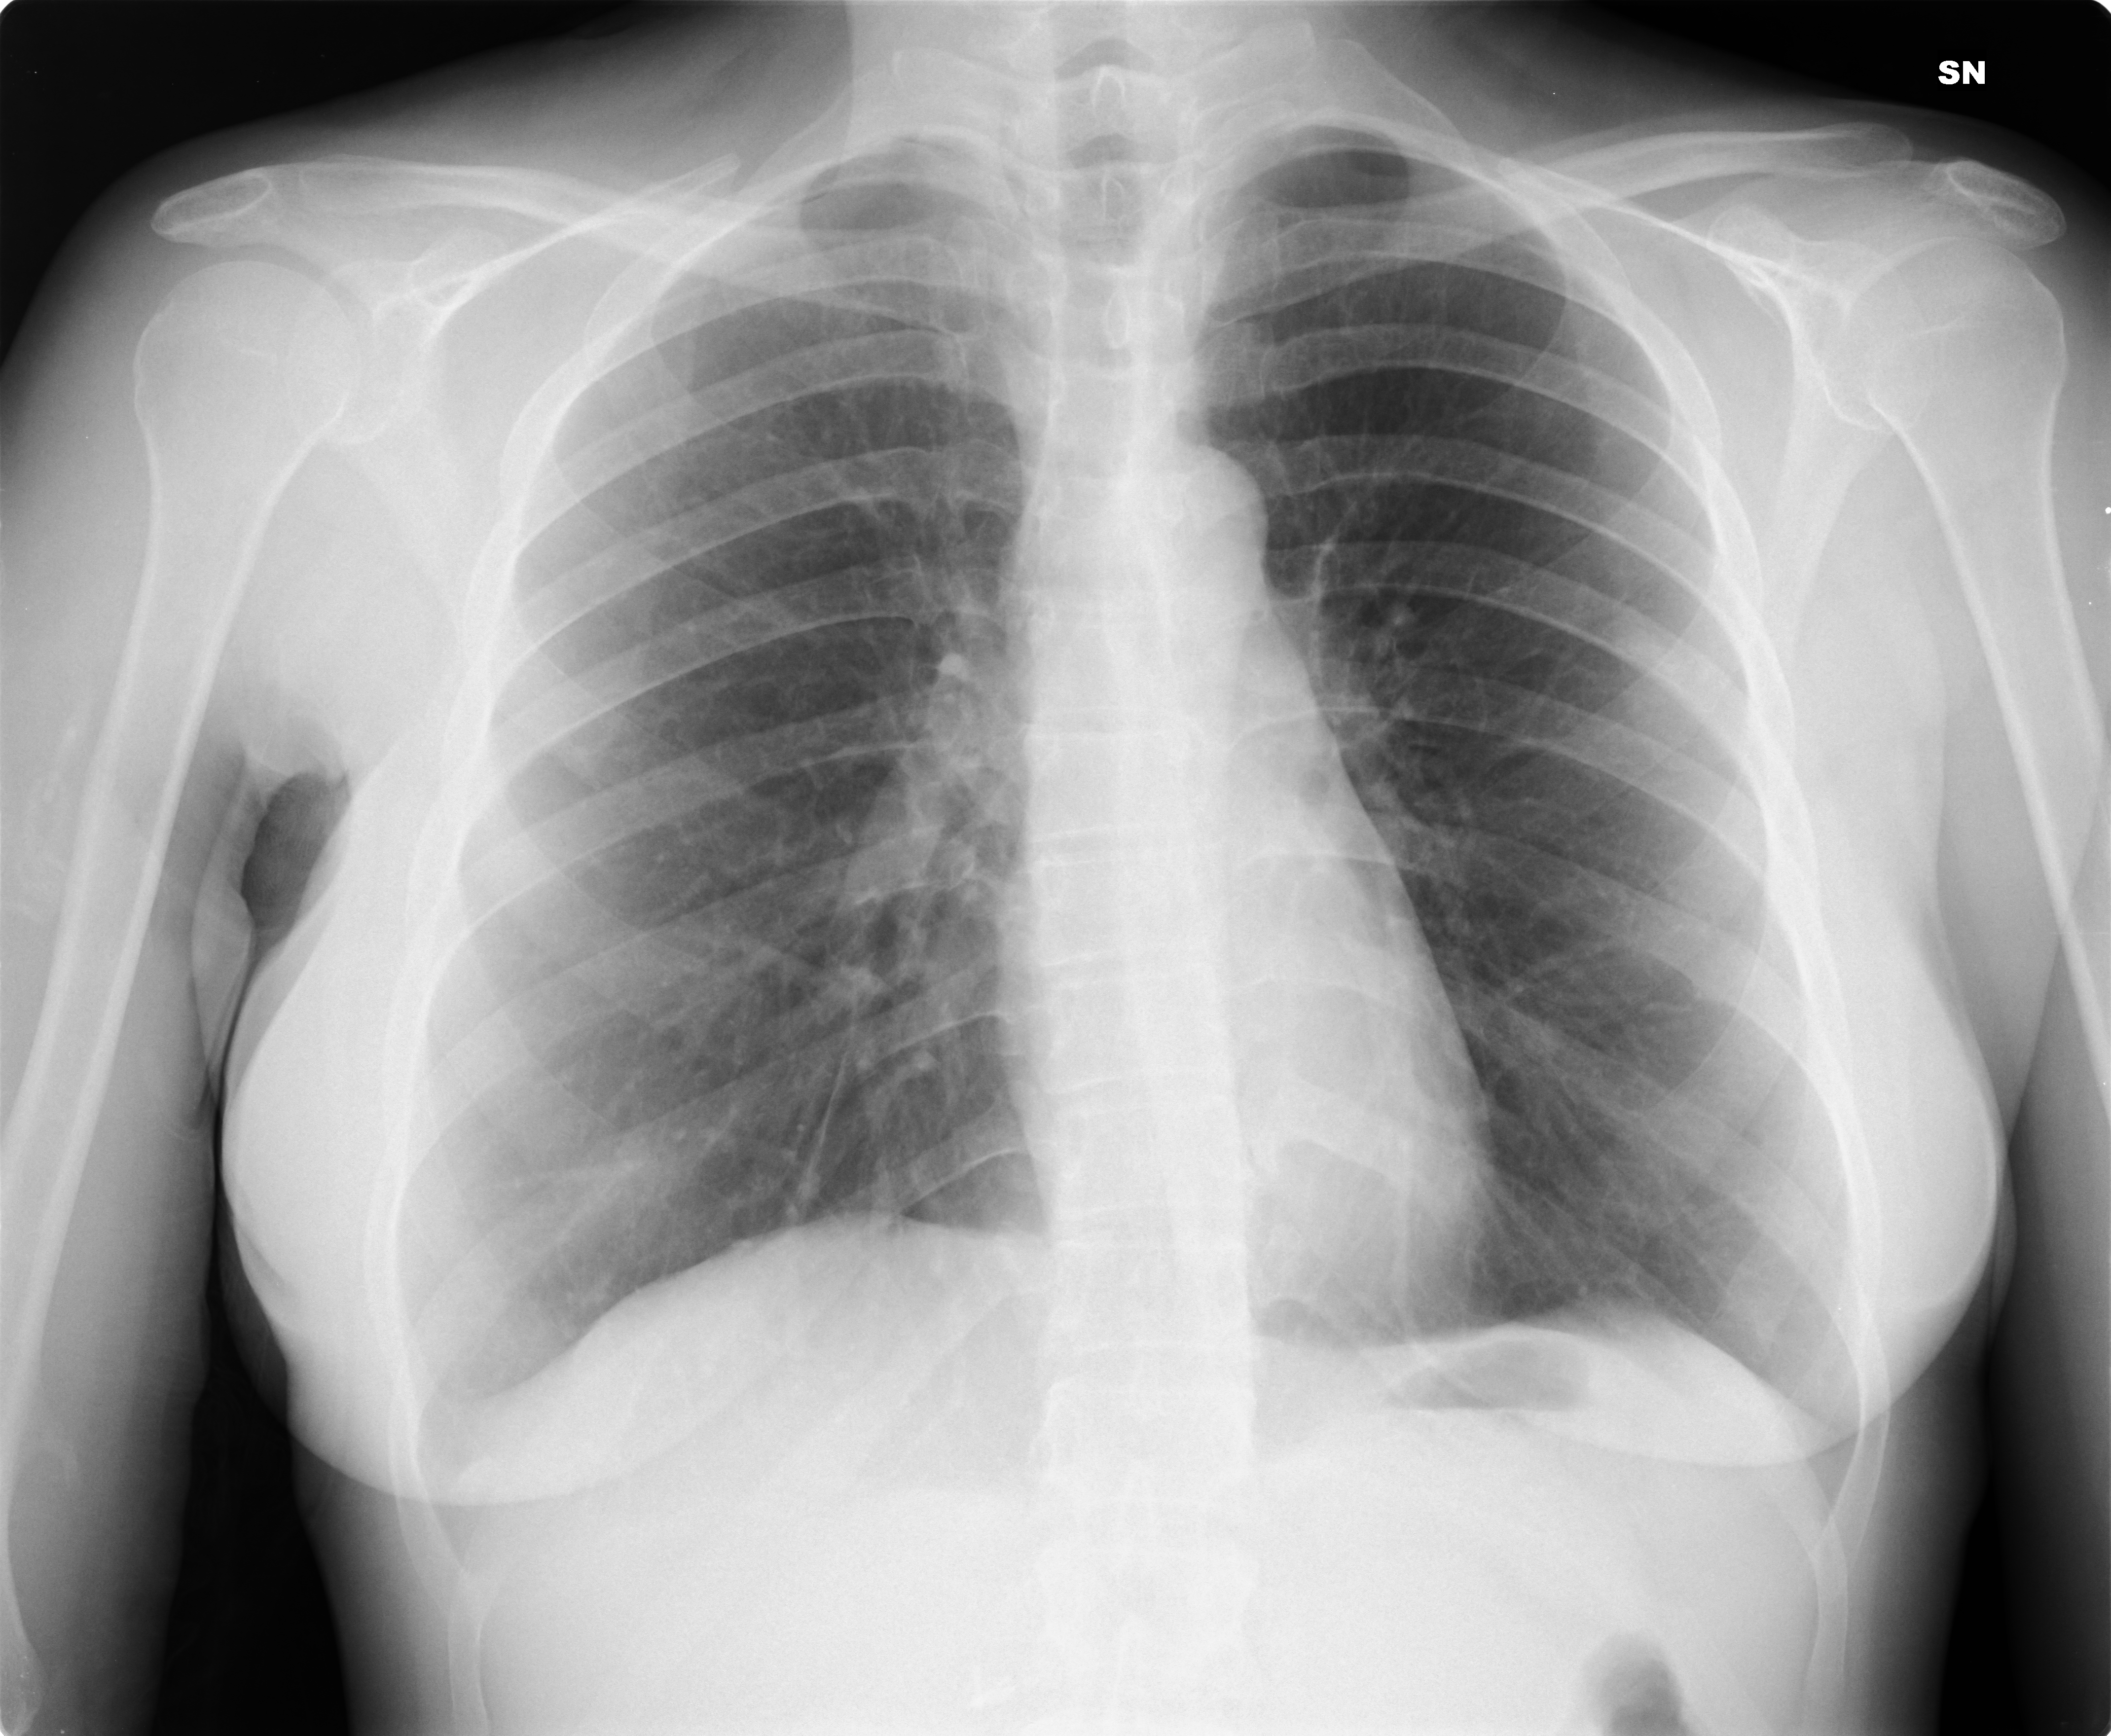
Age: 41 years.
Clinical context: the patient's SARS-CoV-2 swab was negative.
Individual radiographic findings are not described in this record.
Study: chest radiograph
Patient sex: female
Radiologists' label: no apparent lung abnormality